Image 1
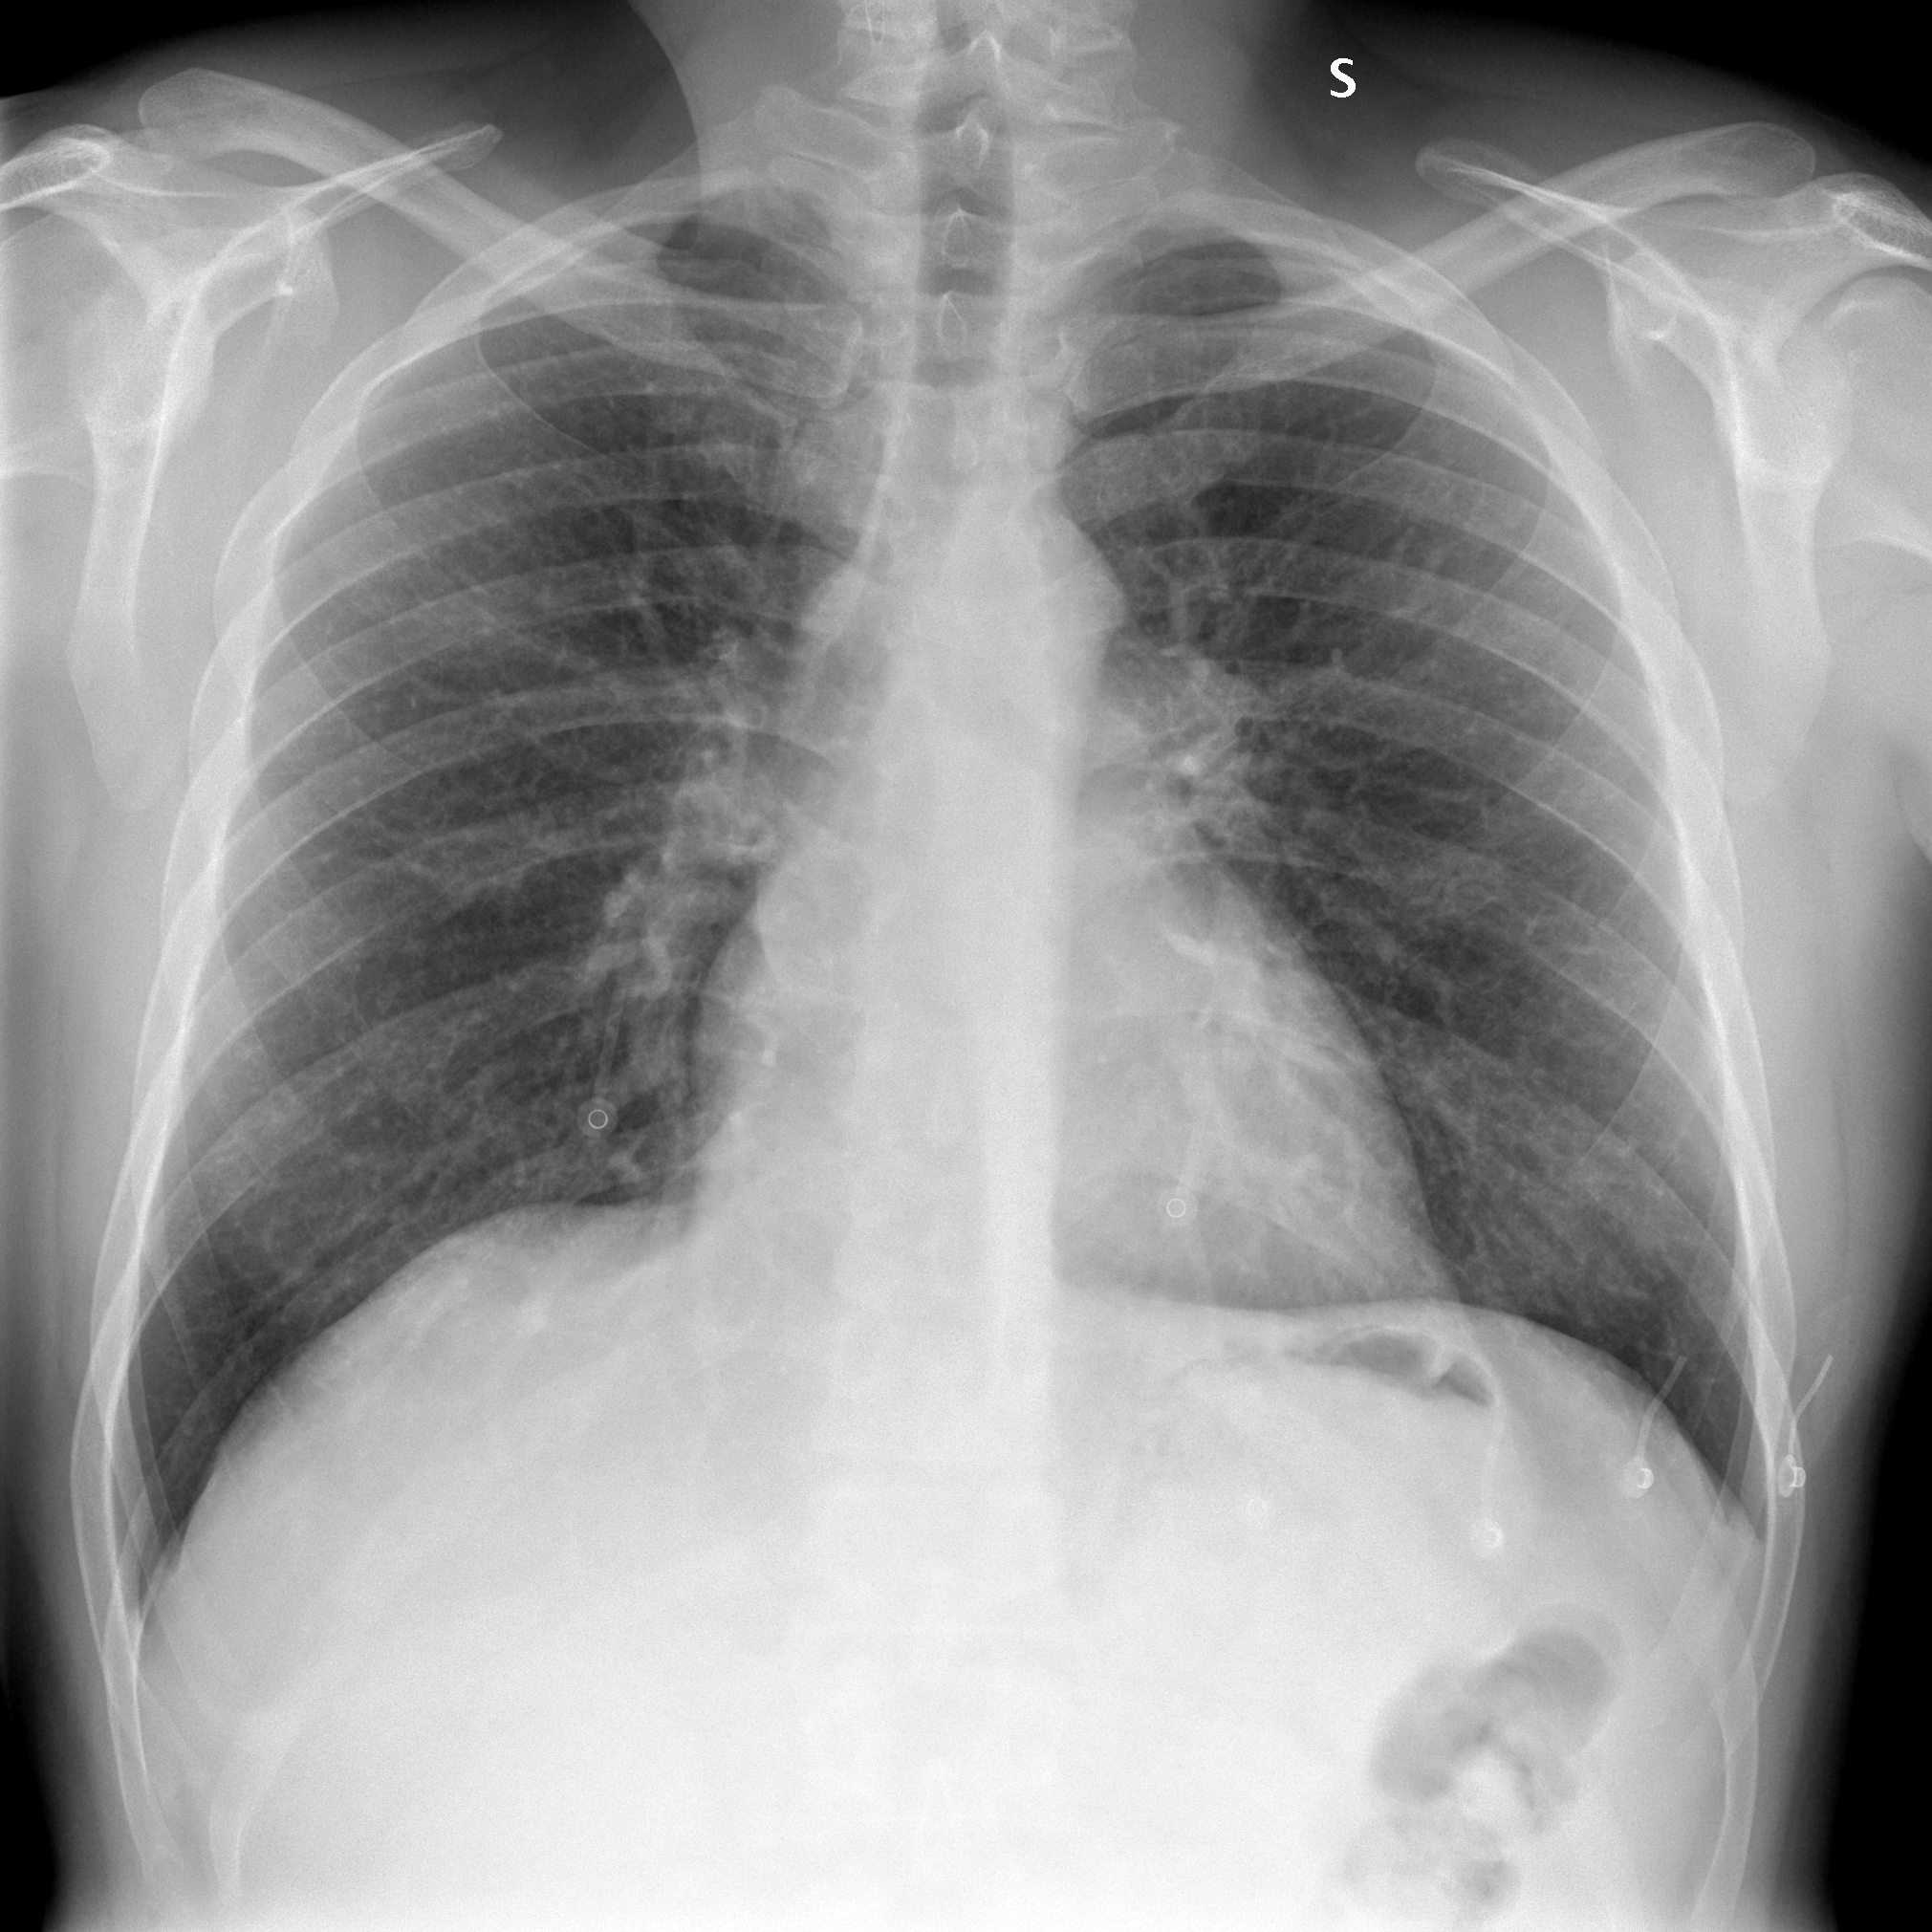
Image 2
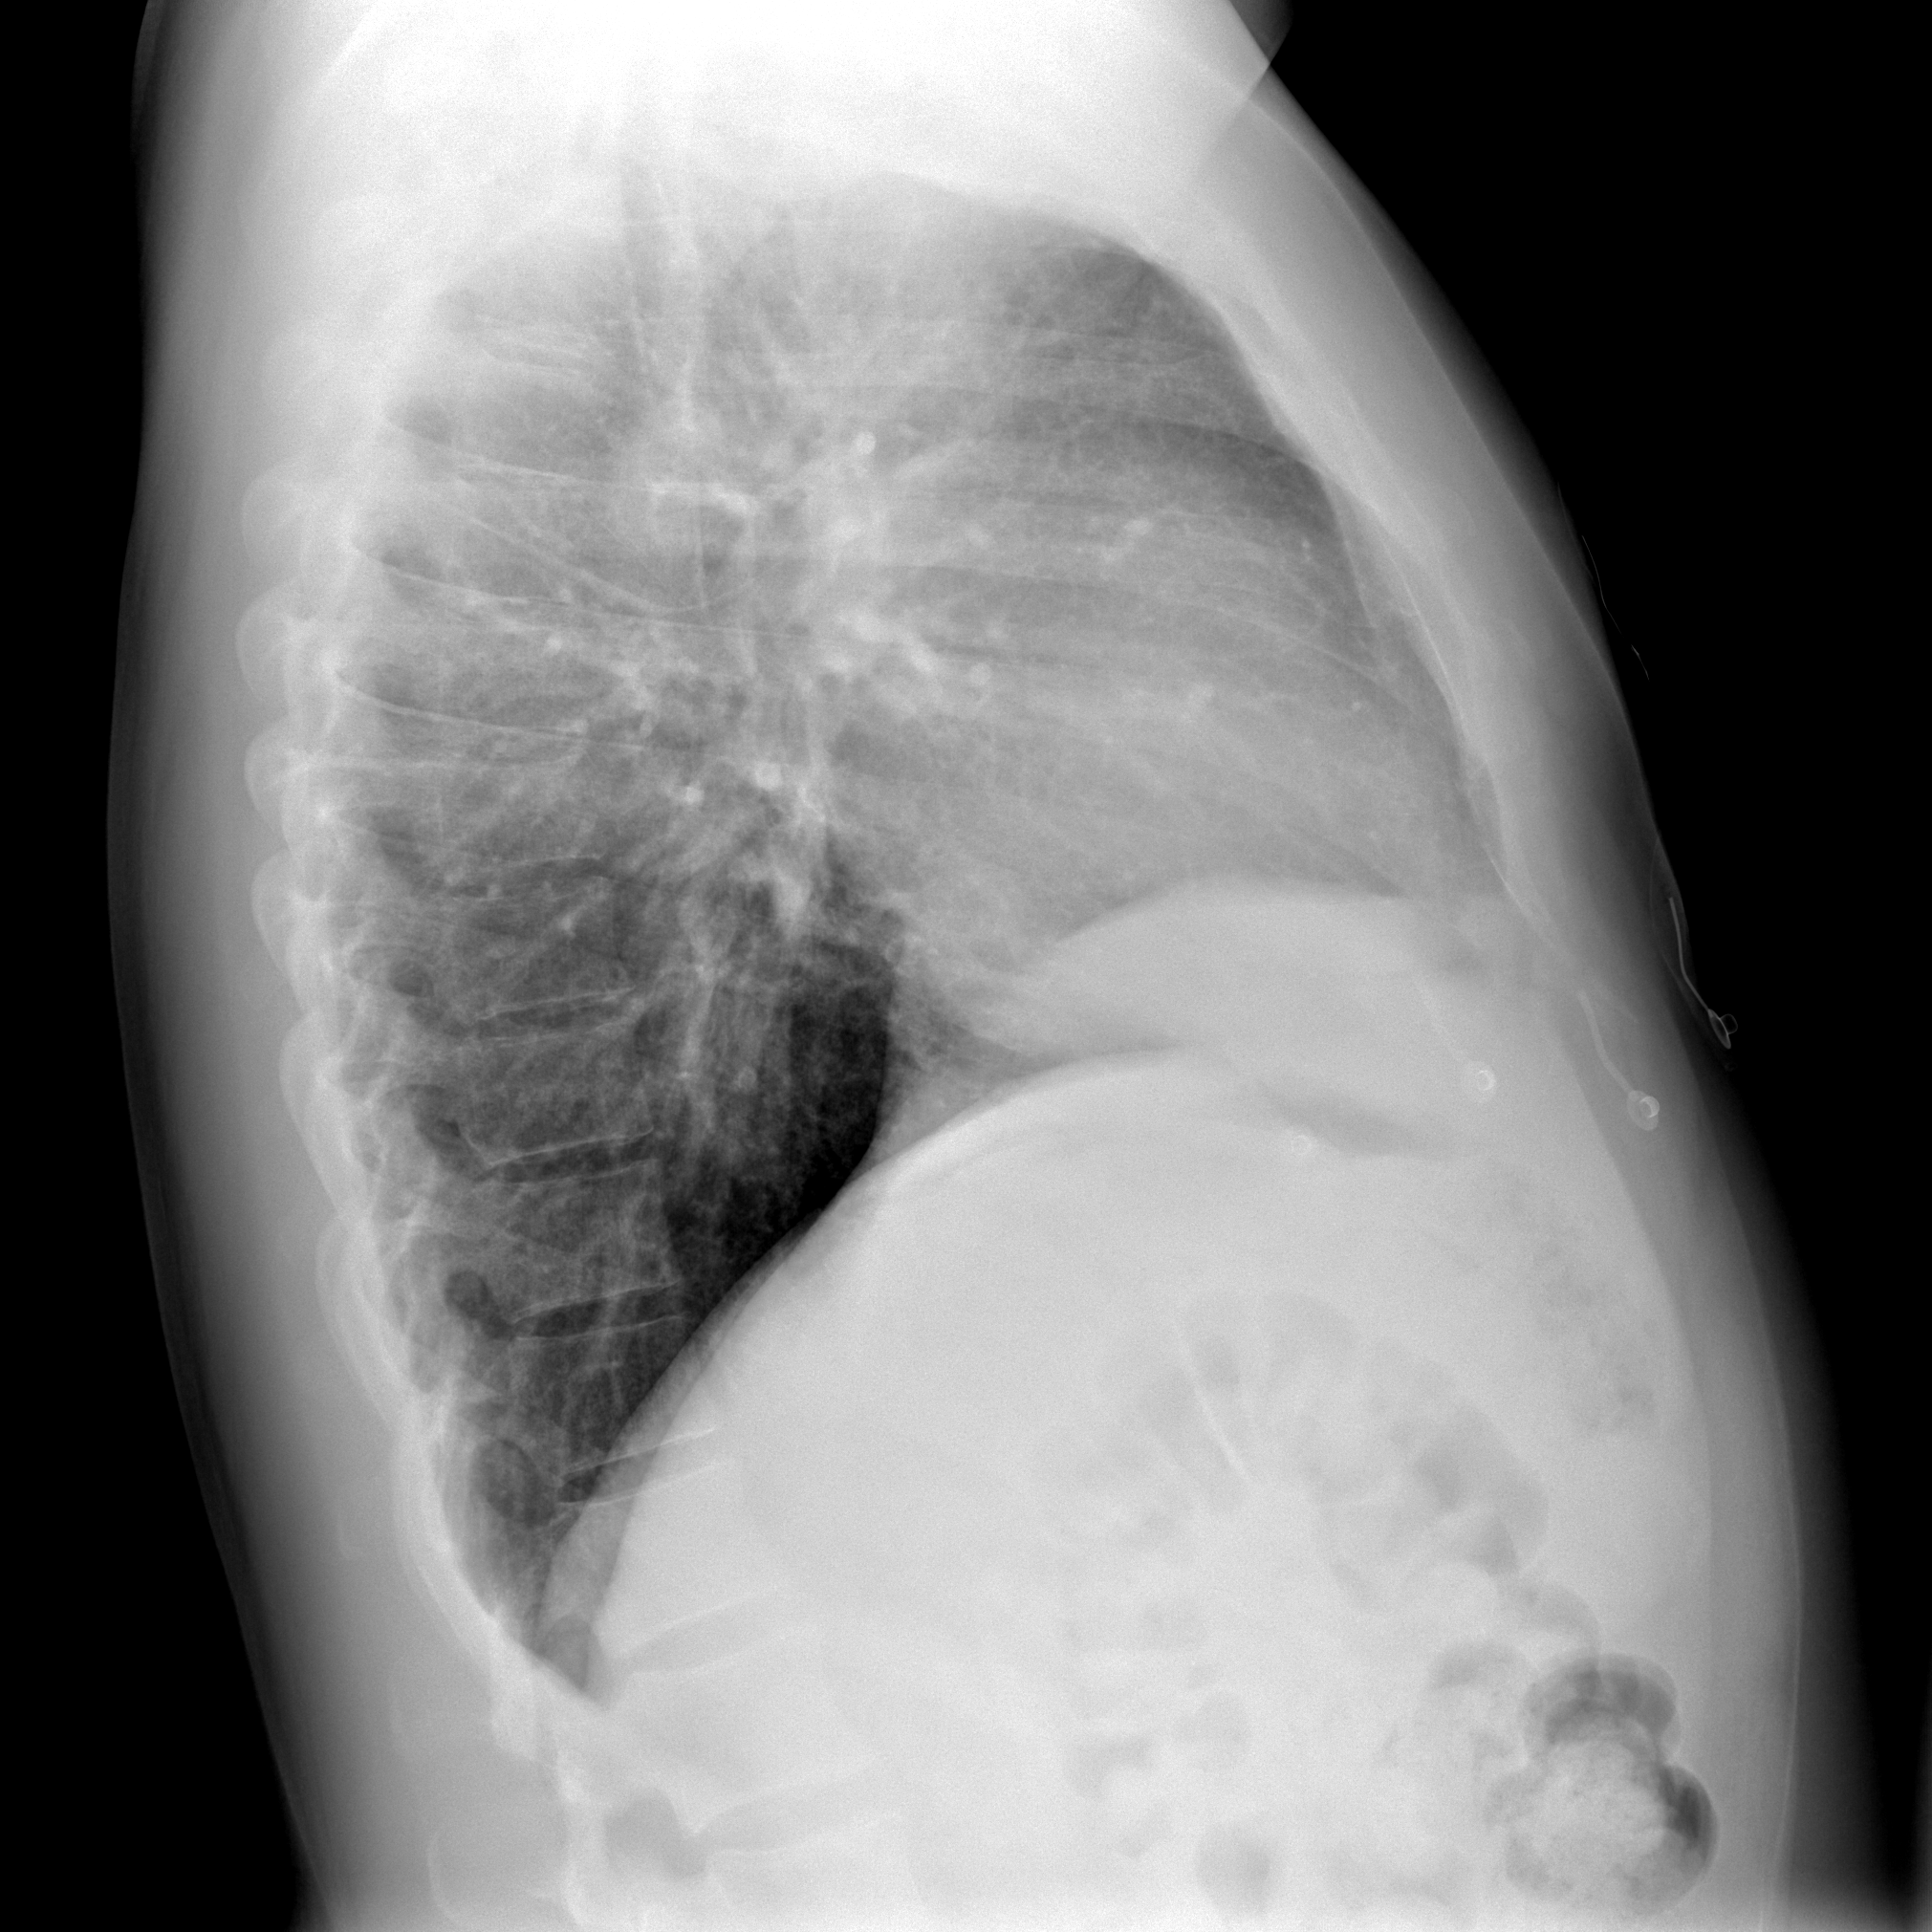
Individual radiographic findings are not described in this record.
Chest X-ray, two images: PA (Image 1), lateral (Image 2).
The nasopharyngeal swab was negative for SARS-CoV-2.
The examination was labelled as showing no apparent lung abnormality.